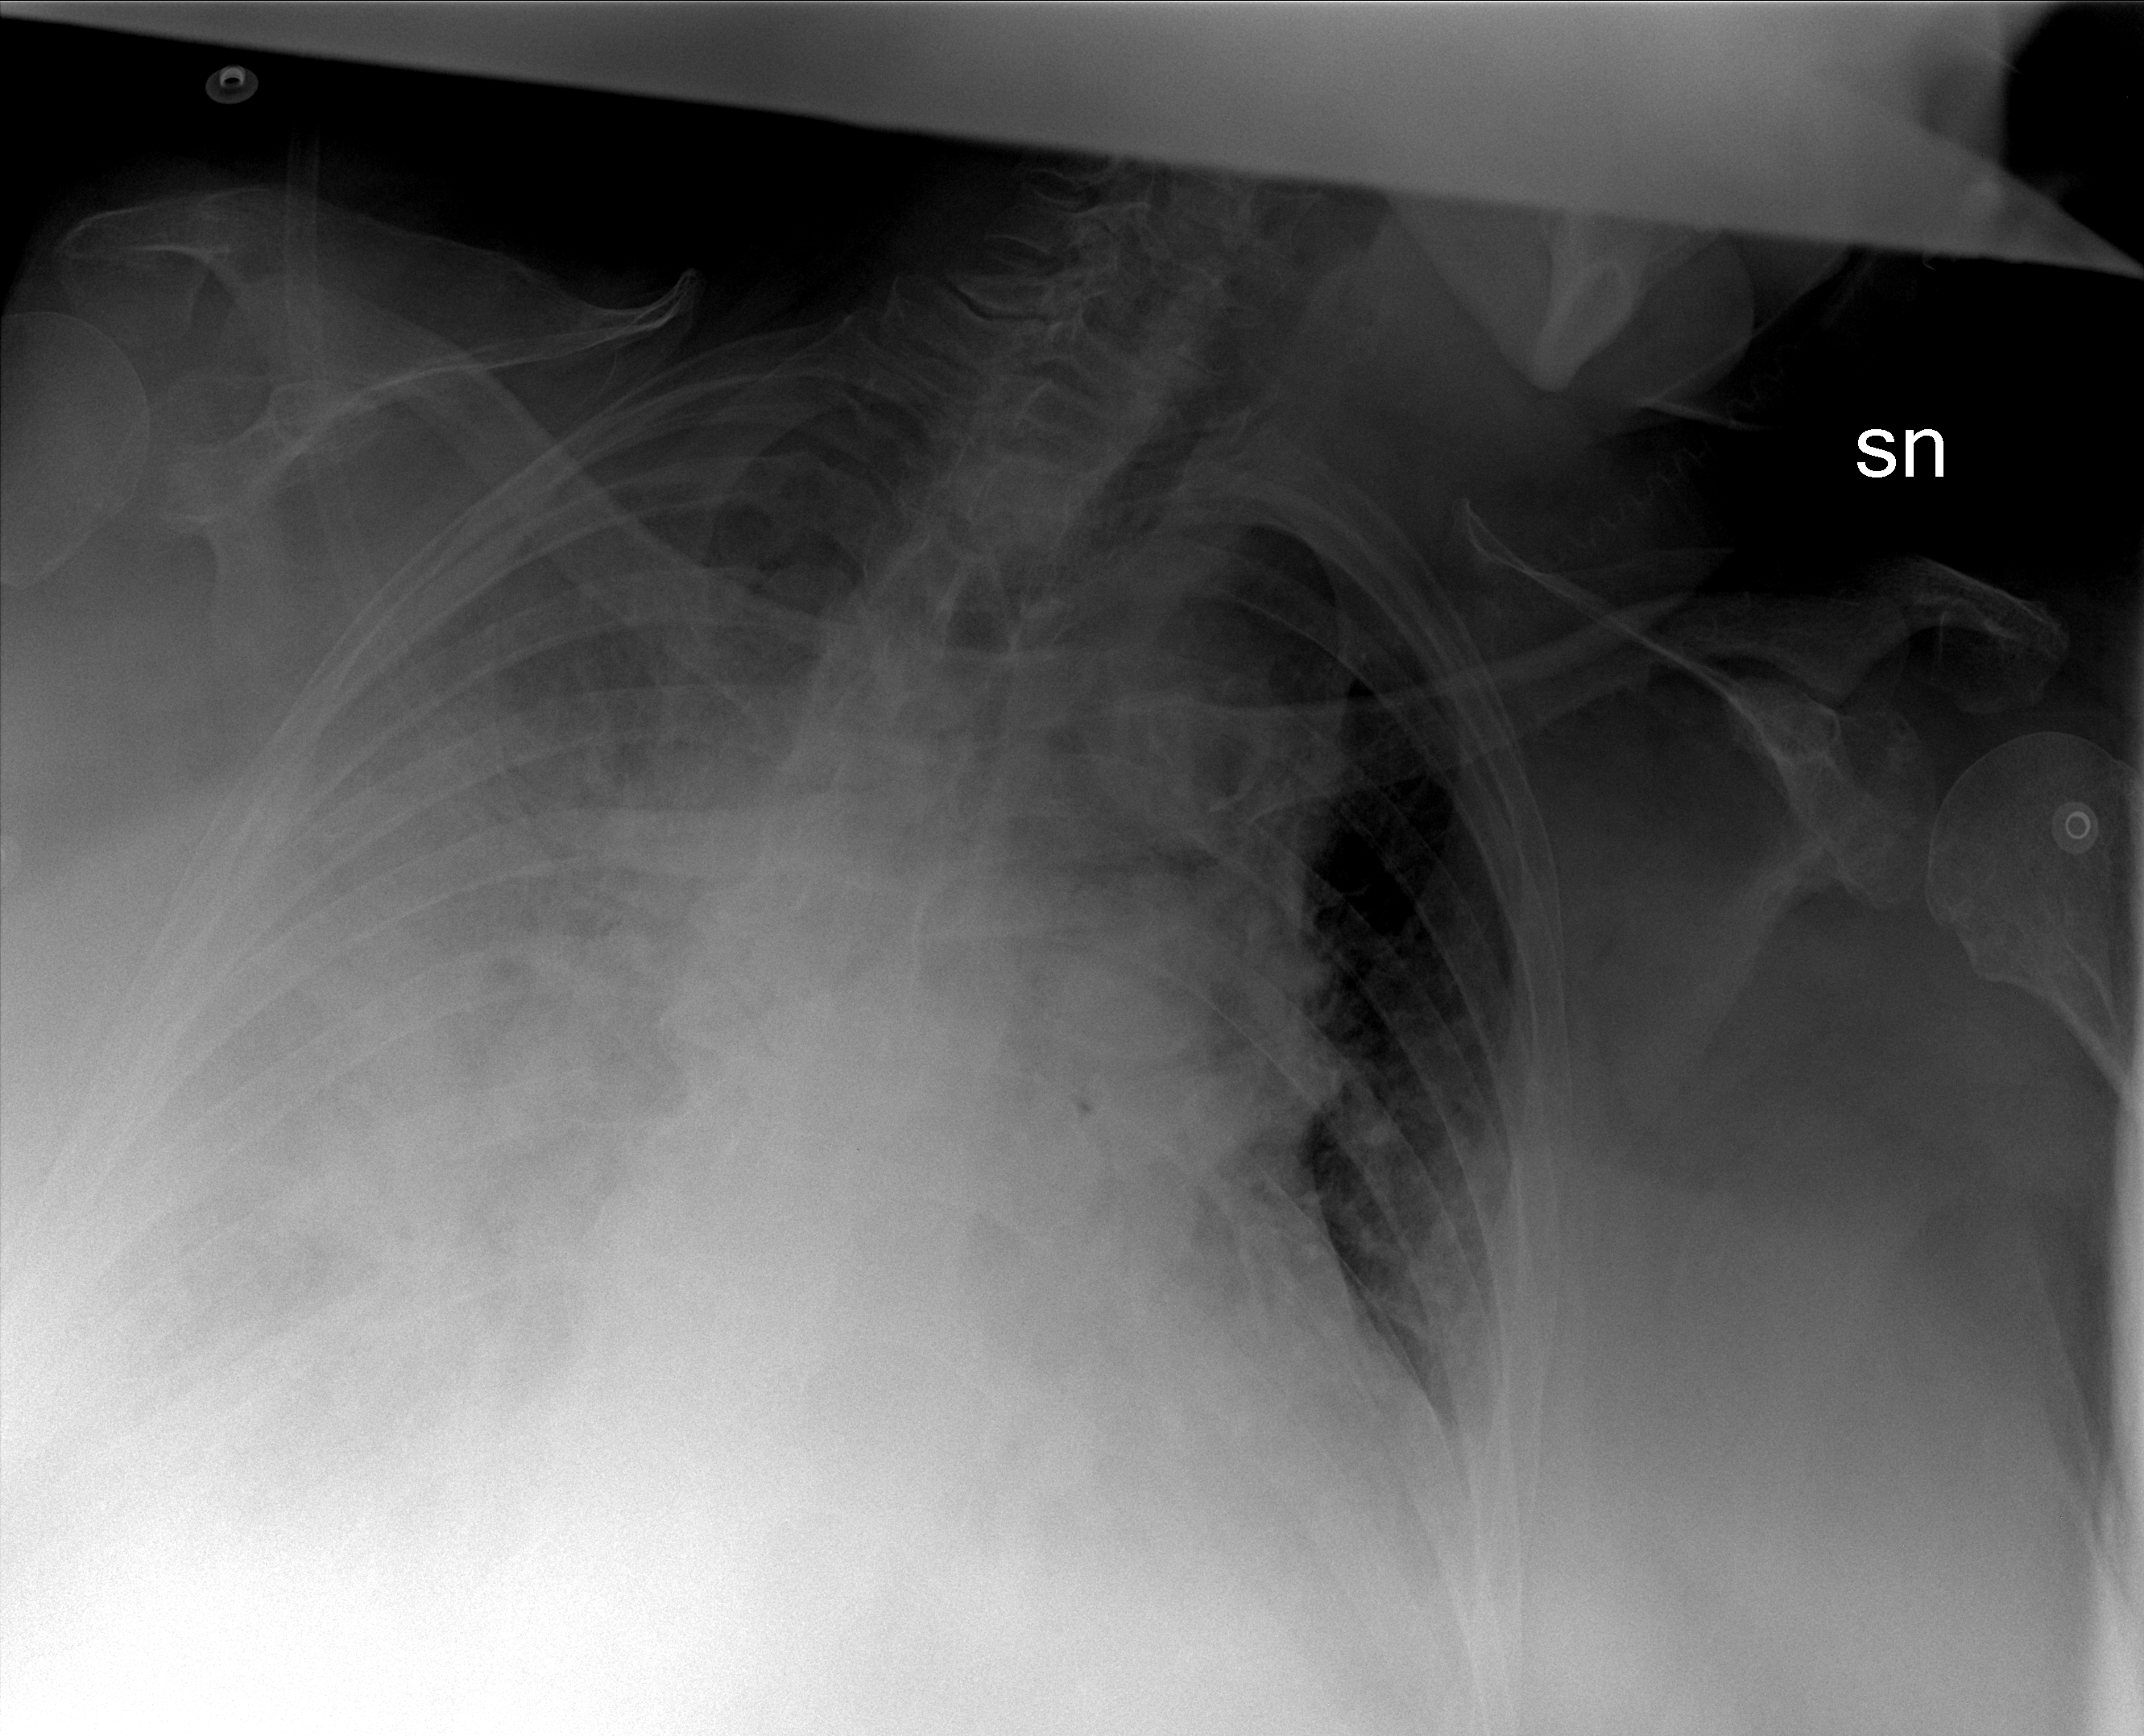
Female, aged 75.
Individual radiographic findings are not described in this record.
Examination: chest radiograph, single anteroposterior (AP) view.
Laboratory testing of a nasopharyngeal swab was negative for SARS-CoV-2.
The examination was labelled abnormal by radiologists.